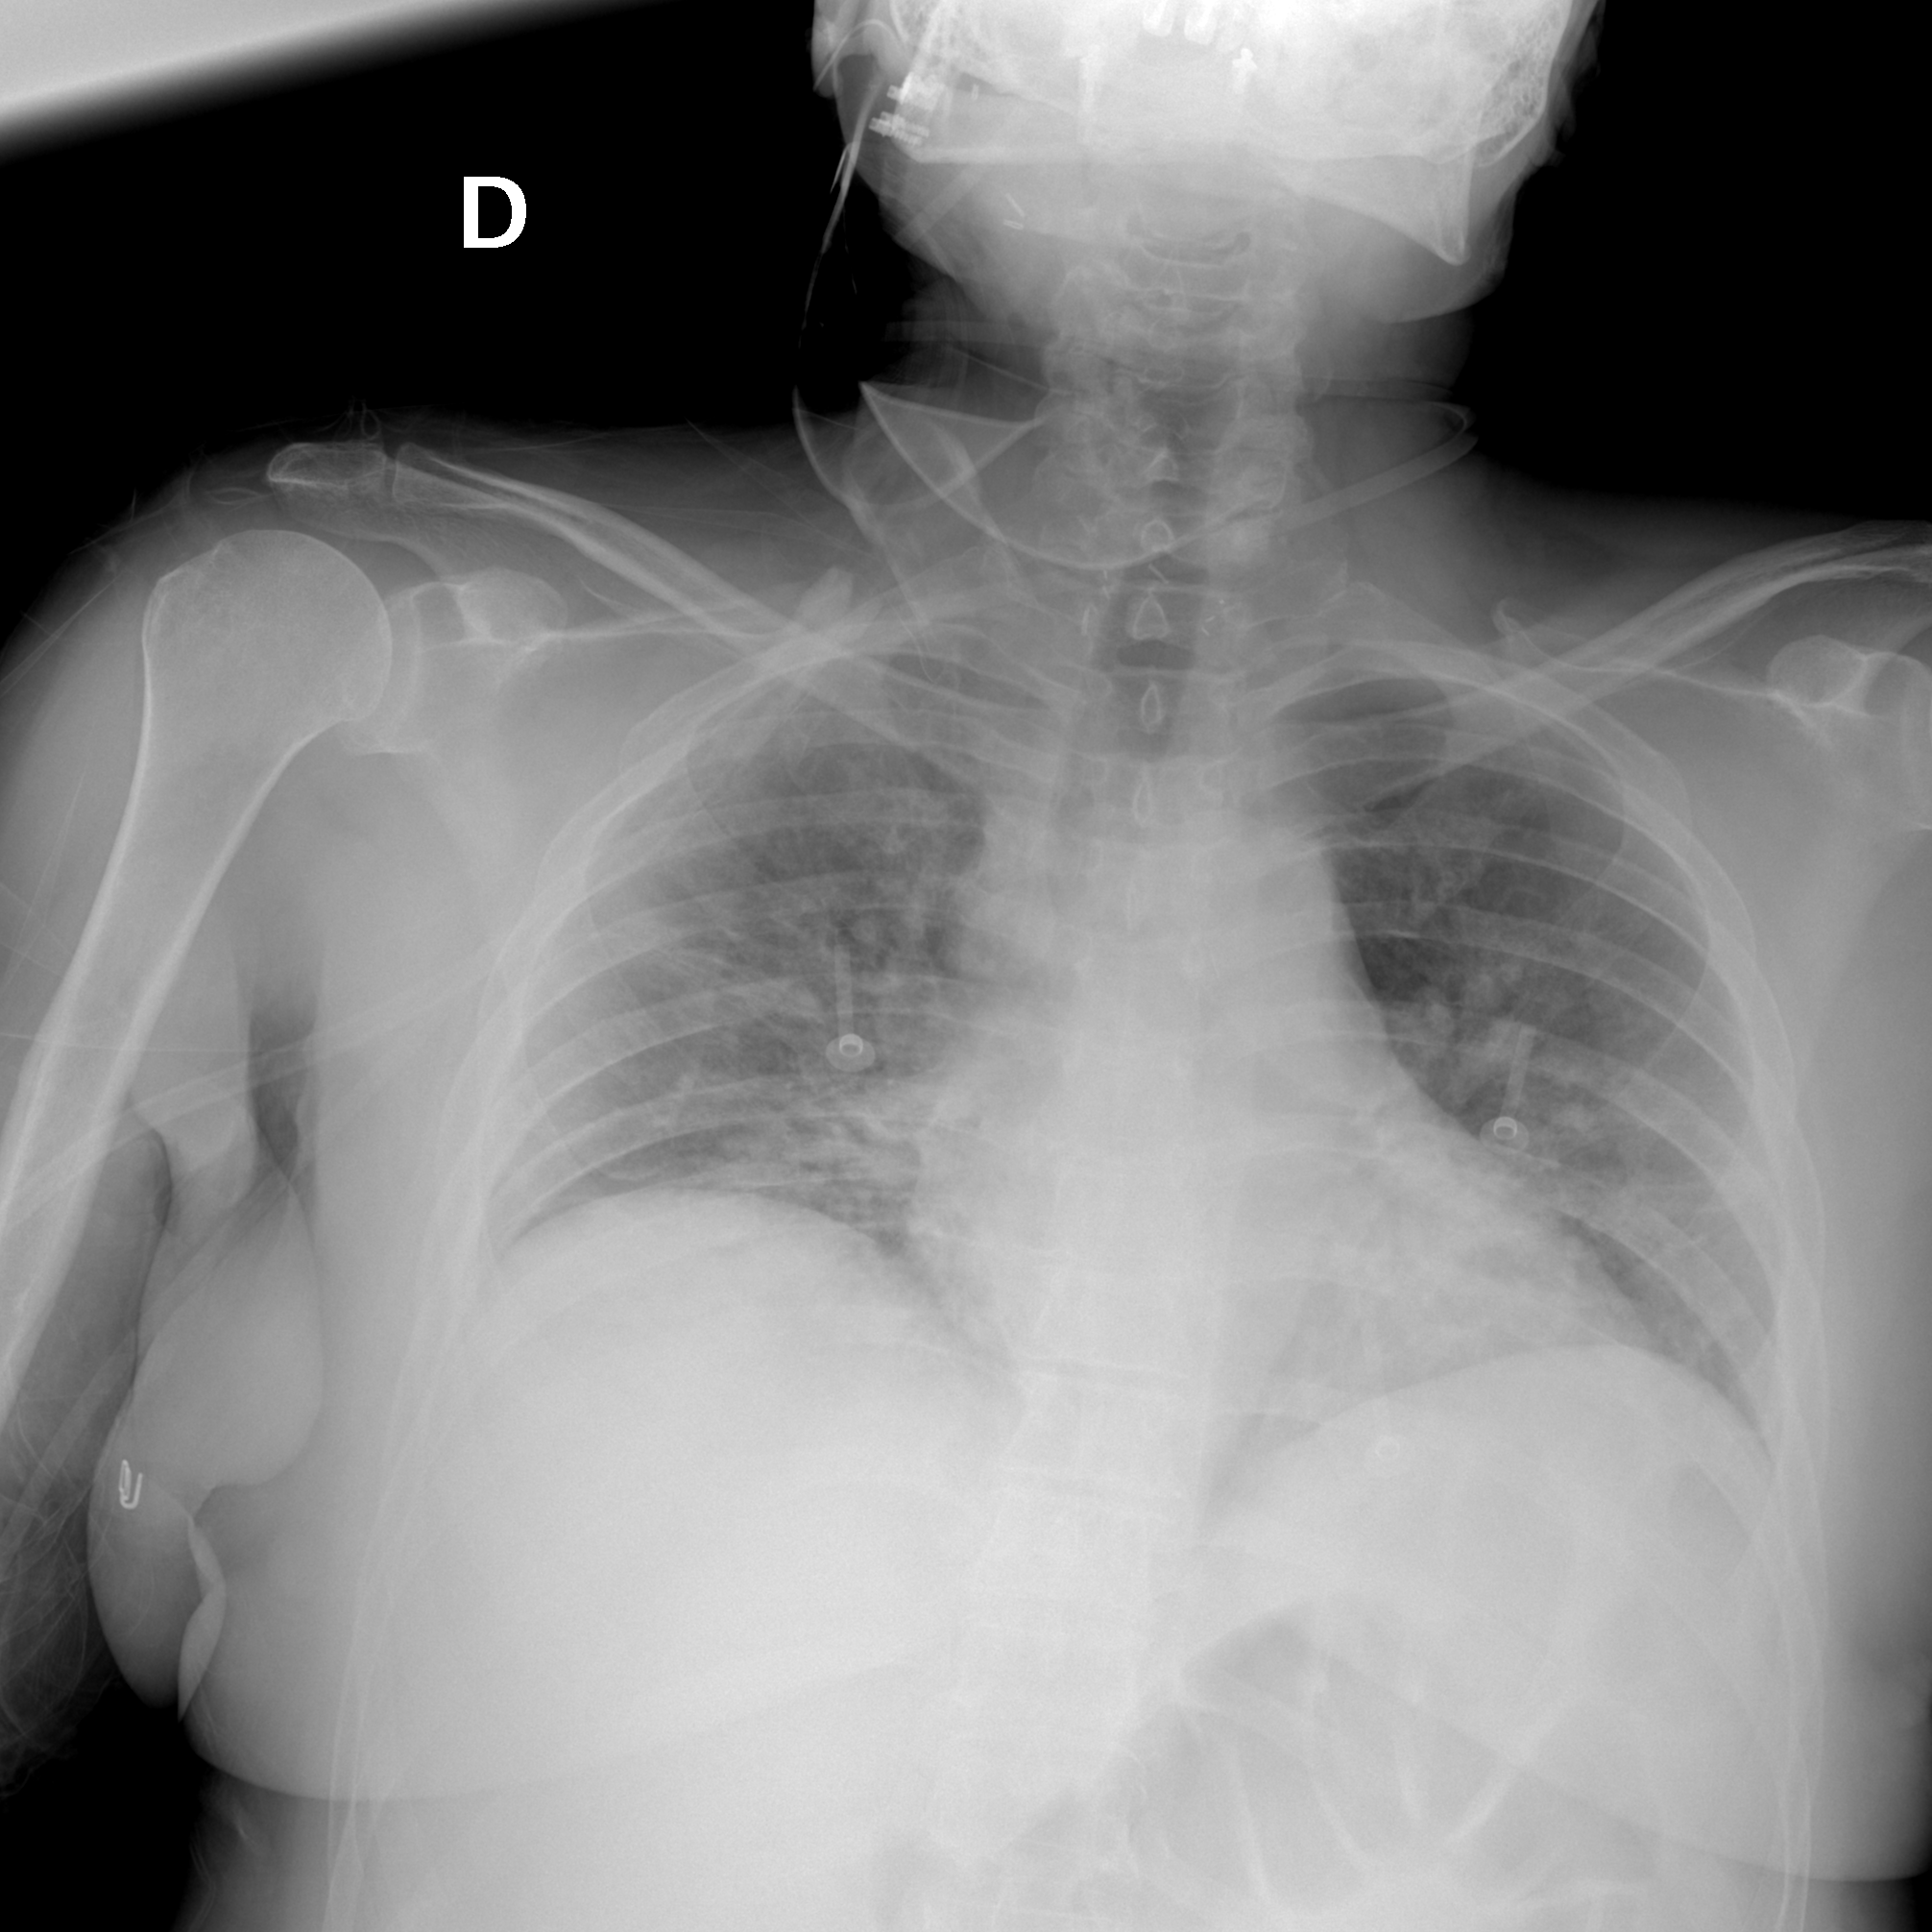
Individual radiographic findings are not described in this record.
CXR, AP.
Laboratory testing of a nasopharyngeal swab was positive for SARS-CoV-2.